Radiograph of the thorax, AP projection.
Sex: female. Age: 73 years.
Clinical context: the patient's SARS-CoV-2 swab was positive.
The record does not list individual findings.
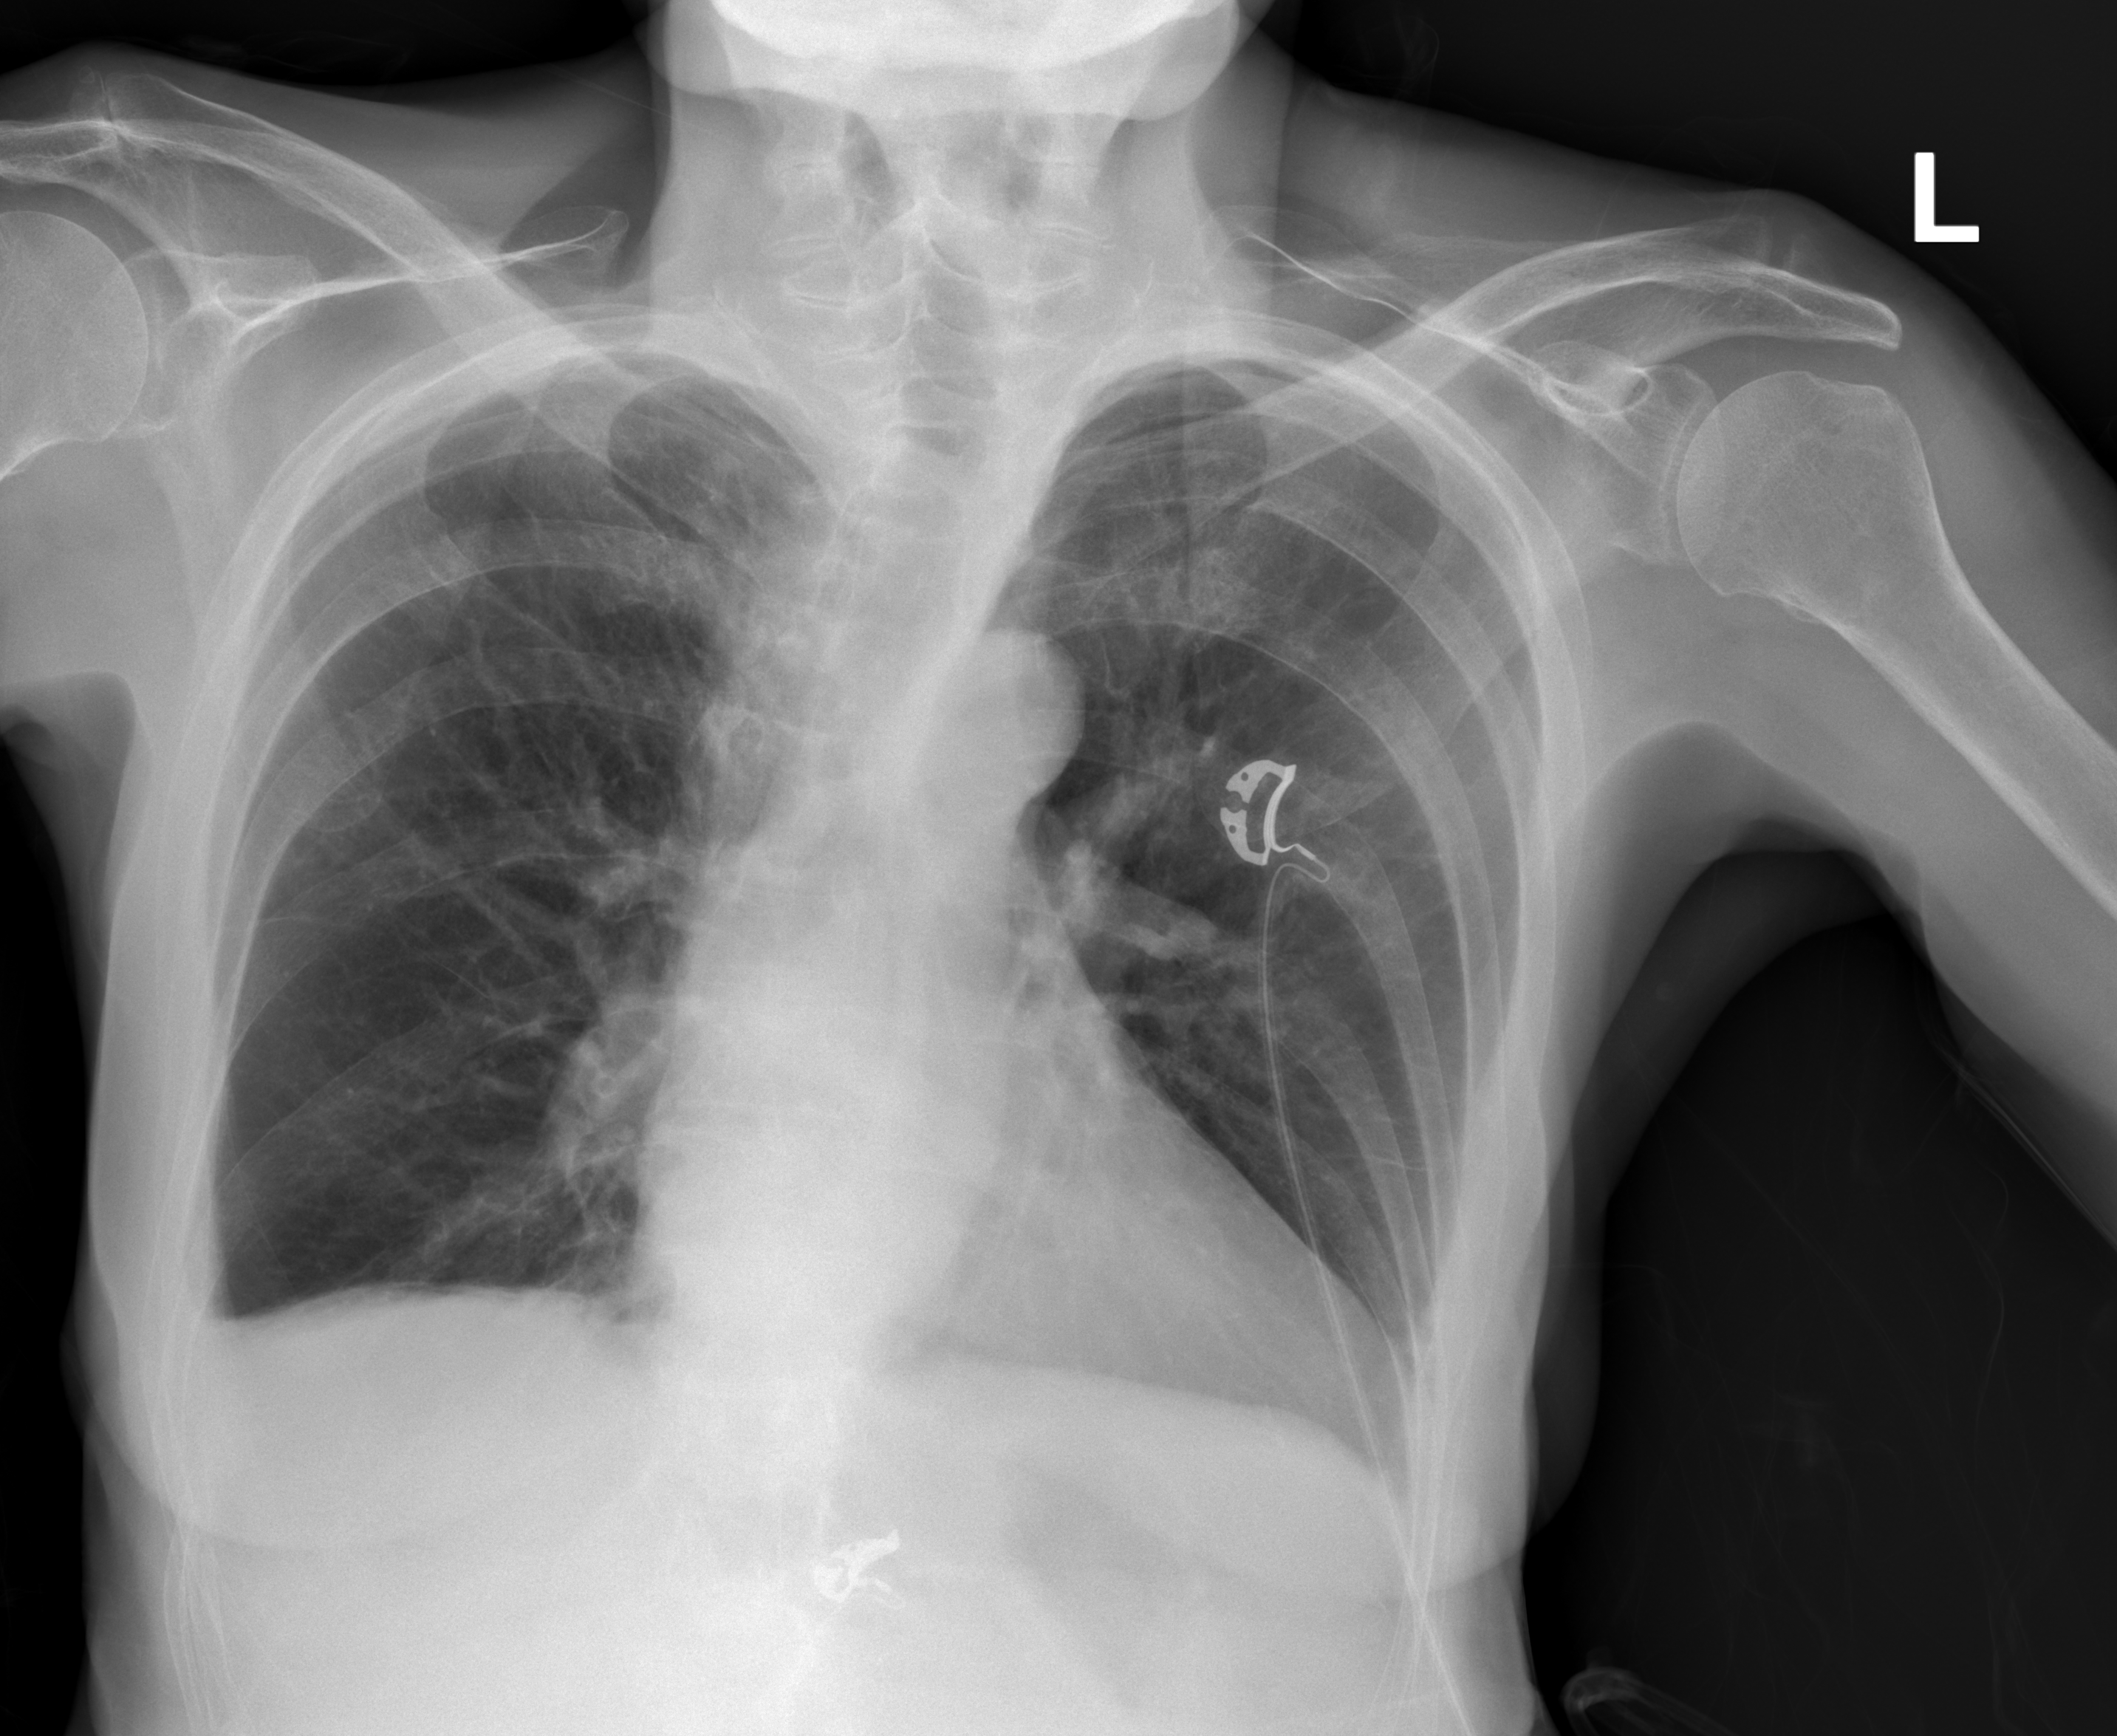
No apparent lung pathology was recorded.